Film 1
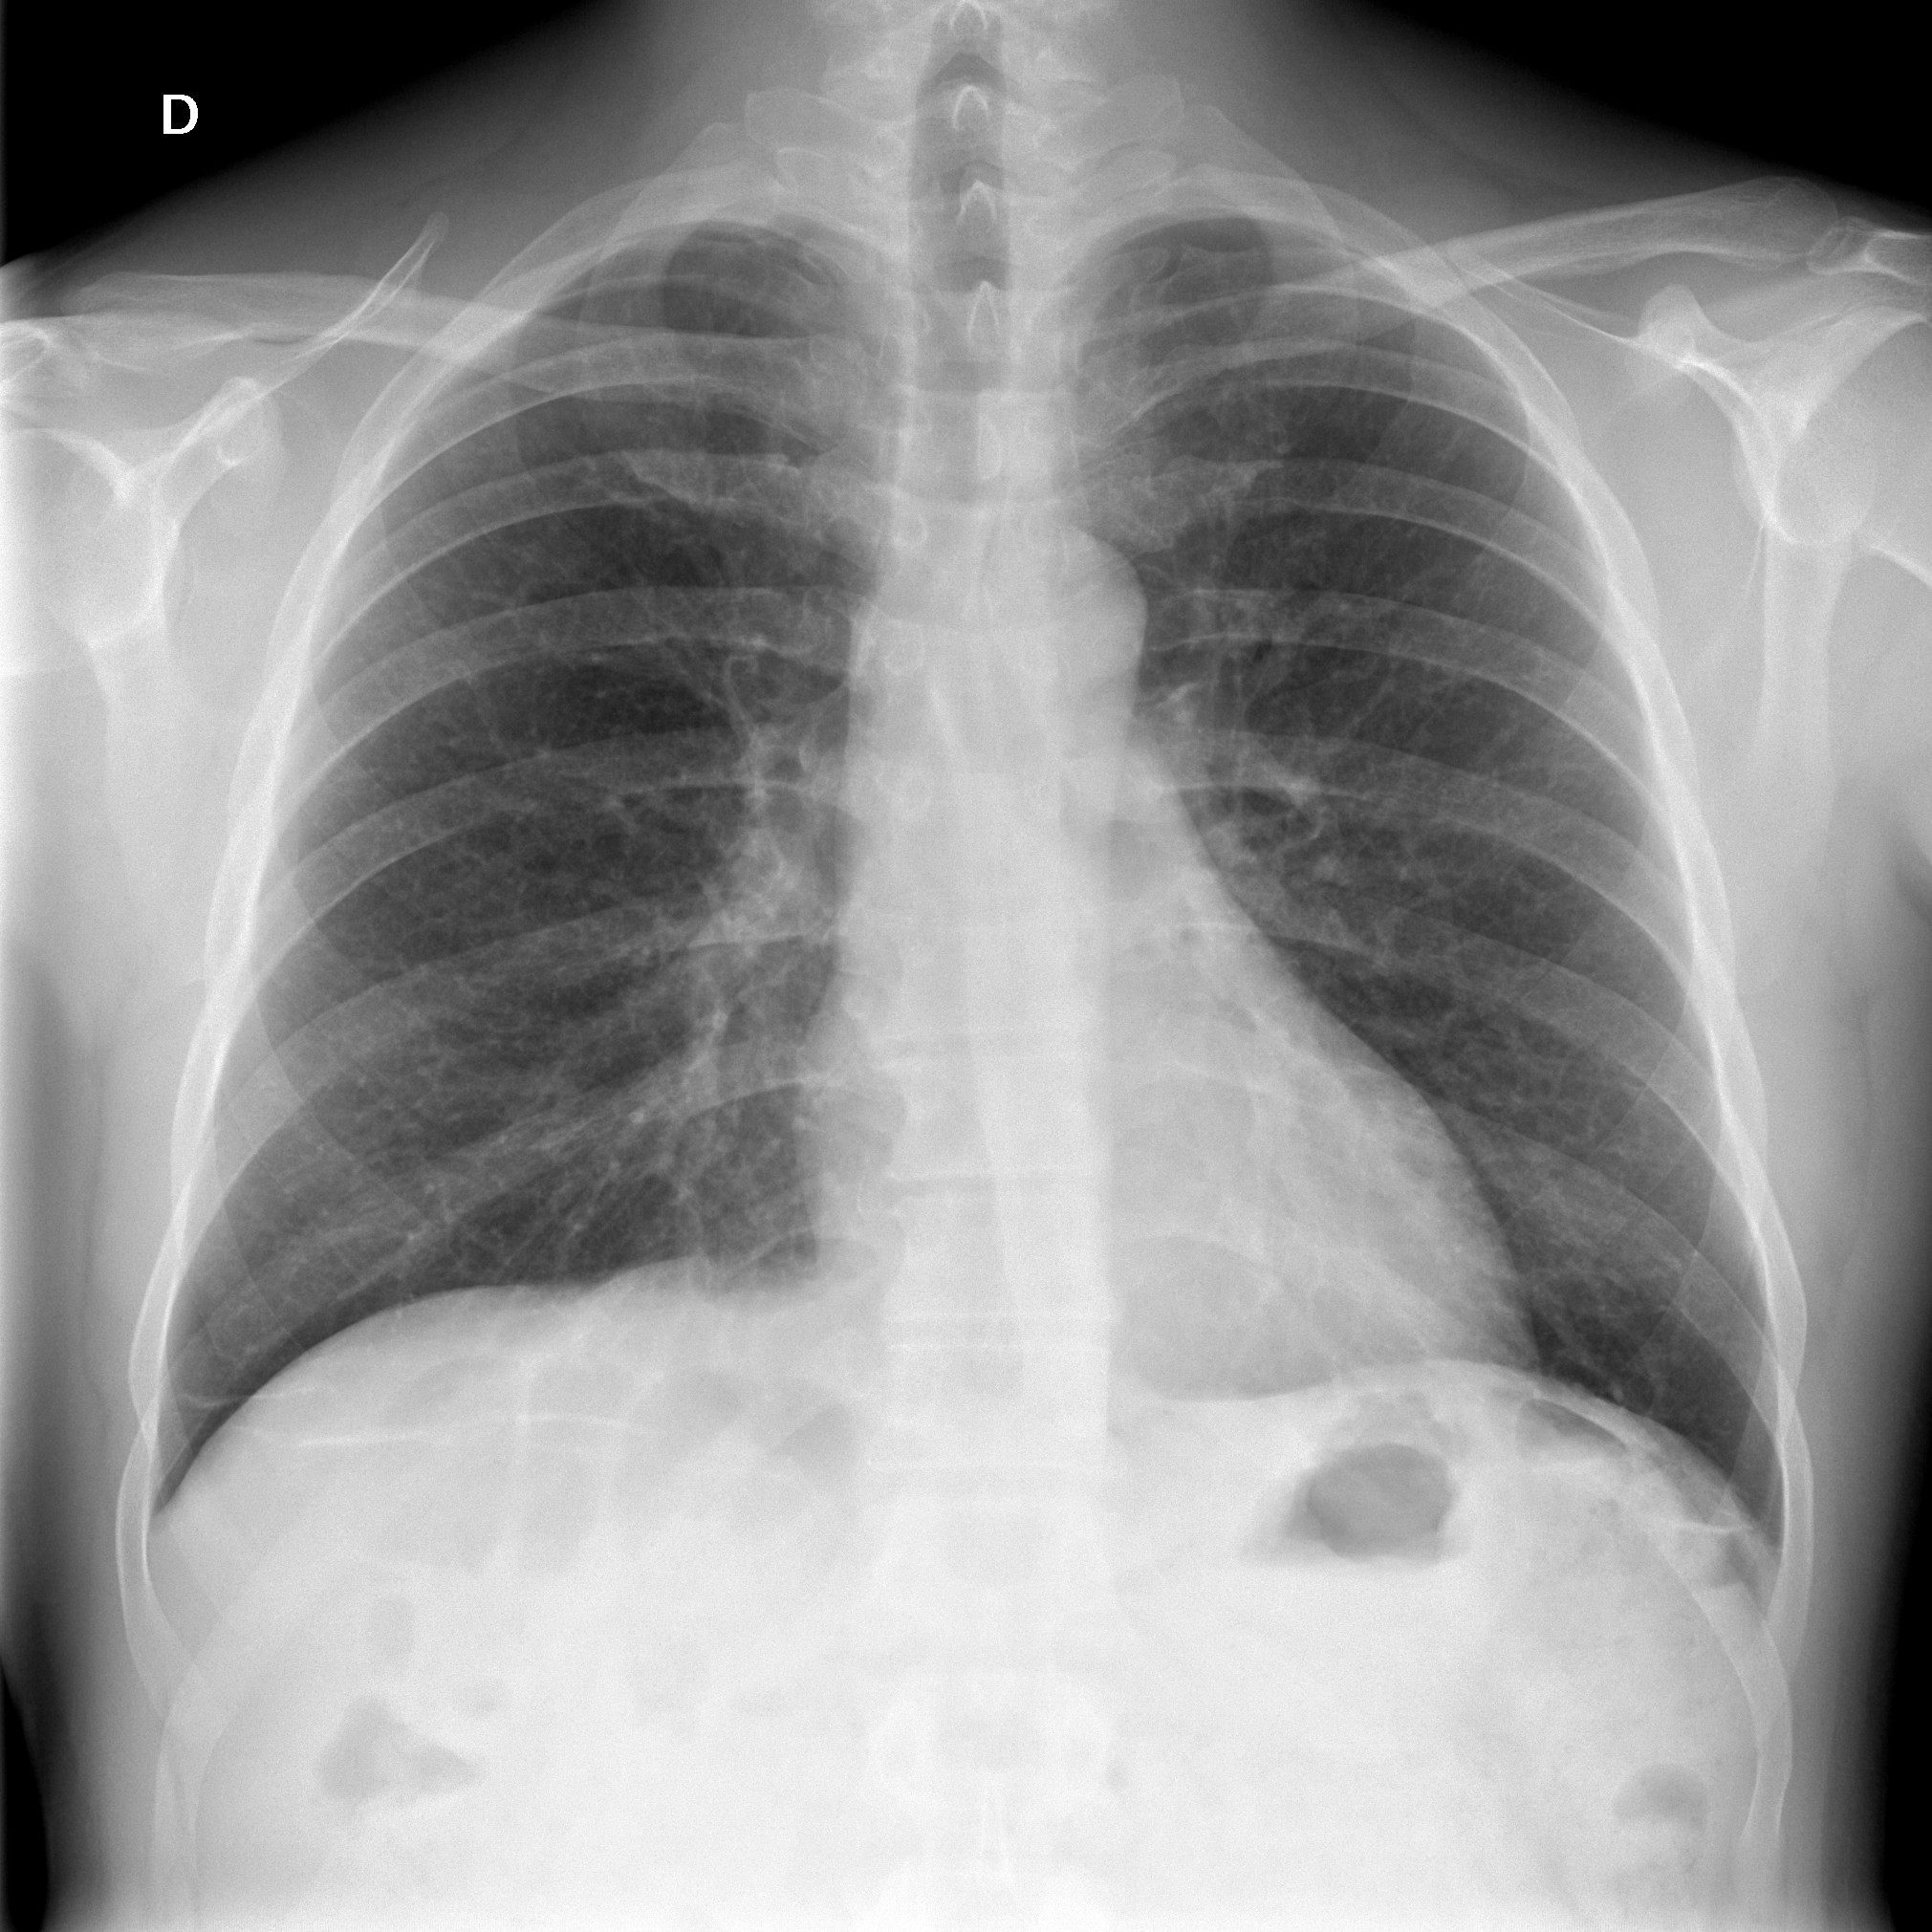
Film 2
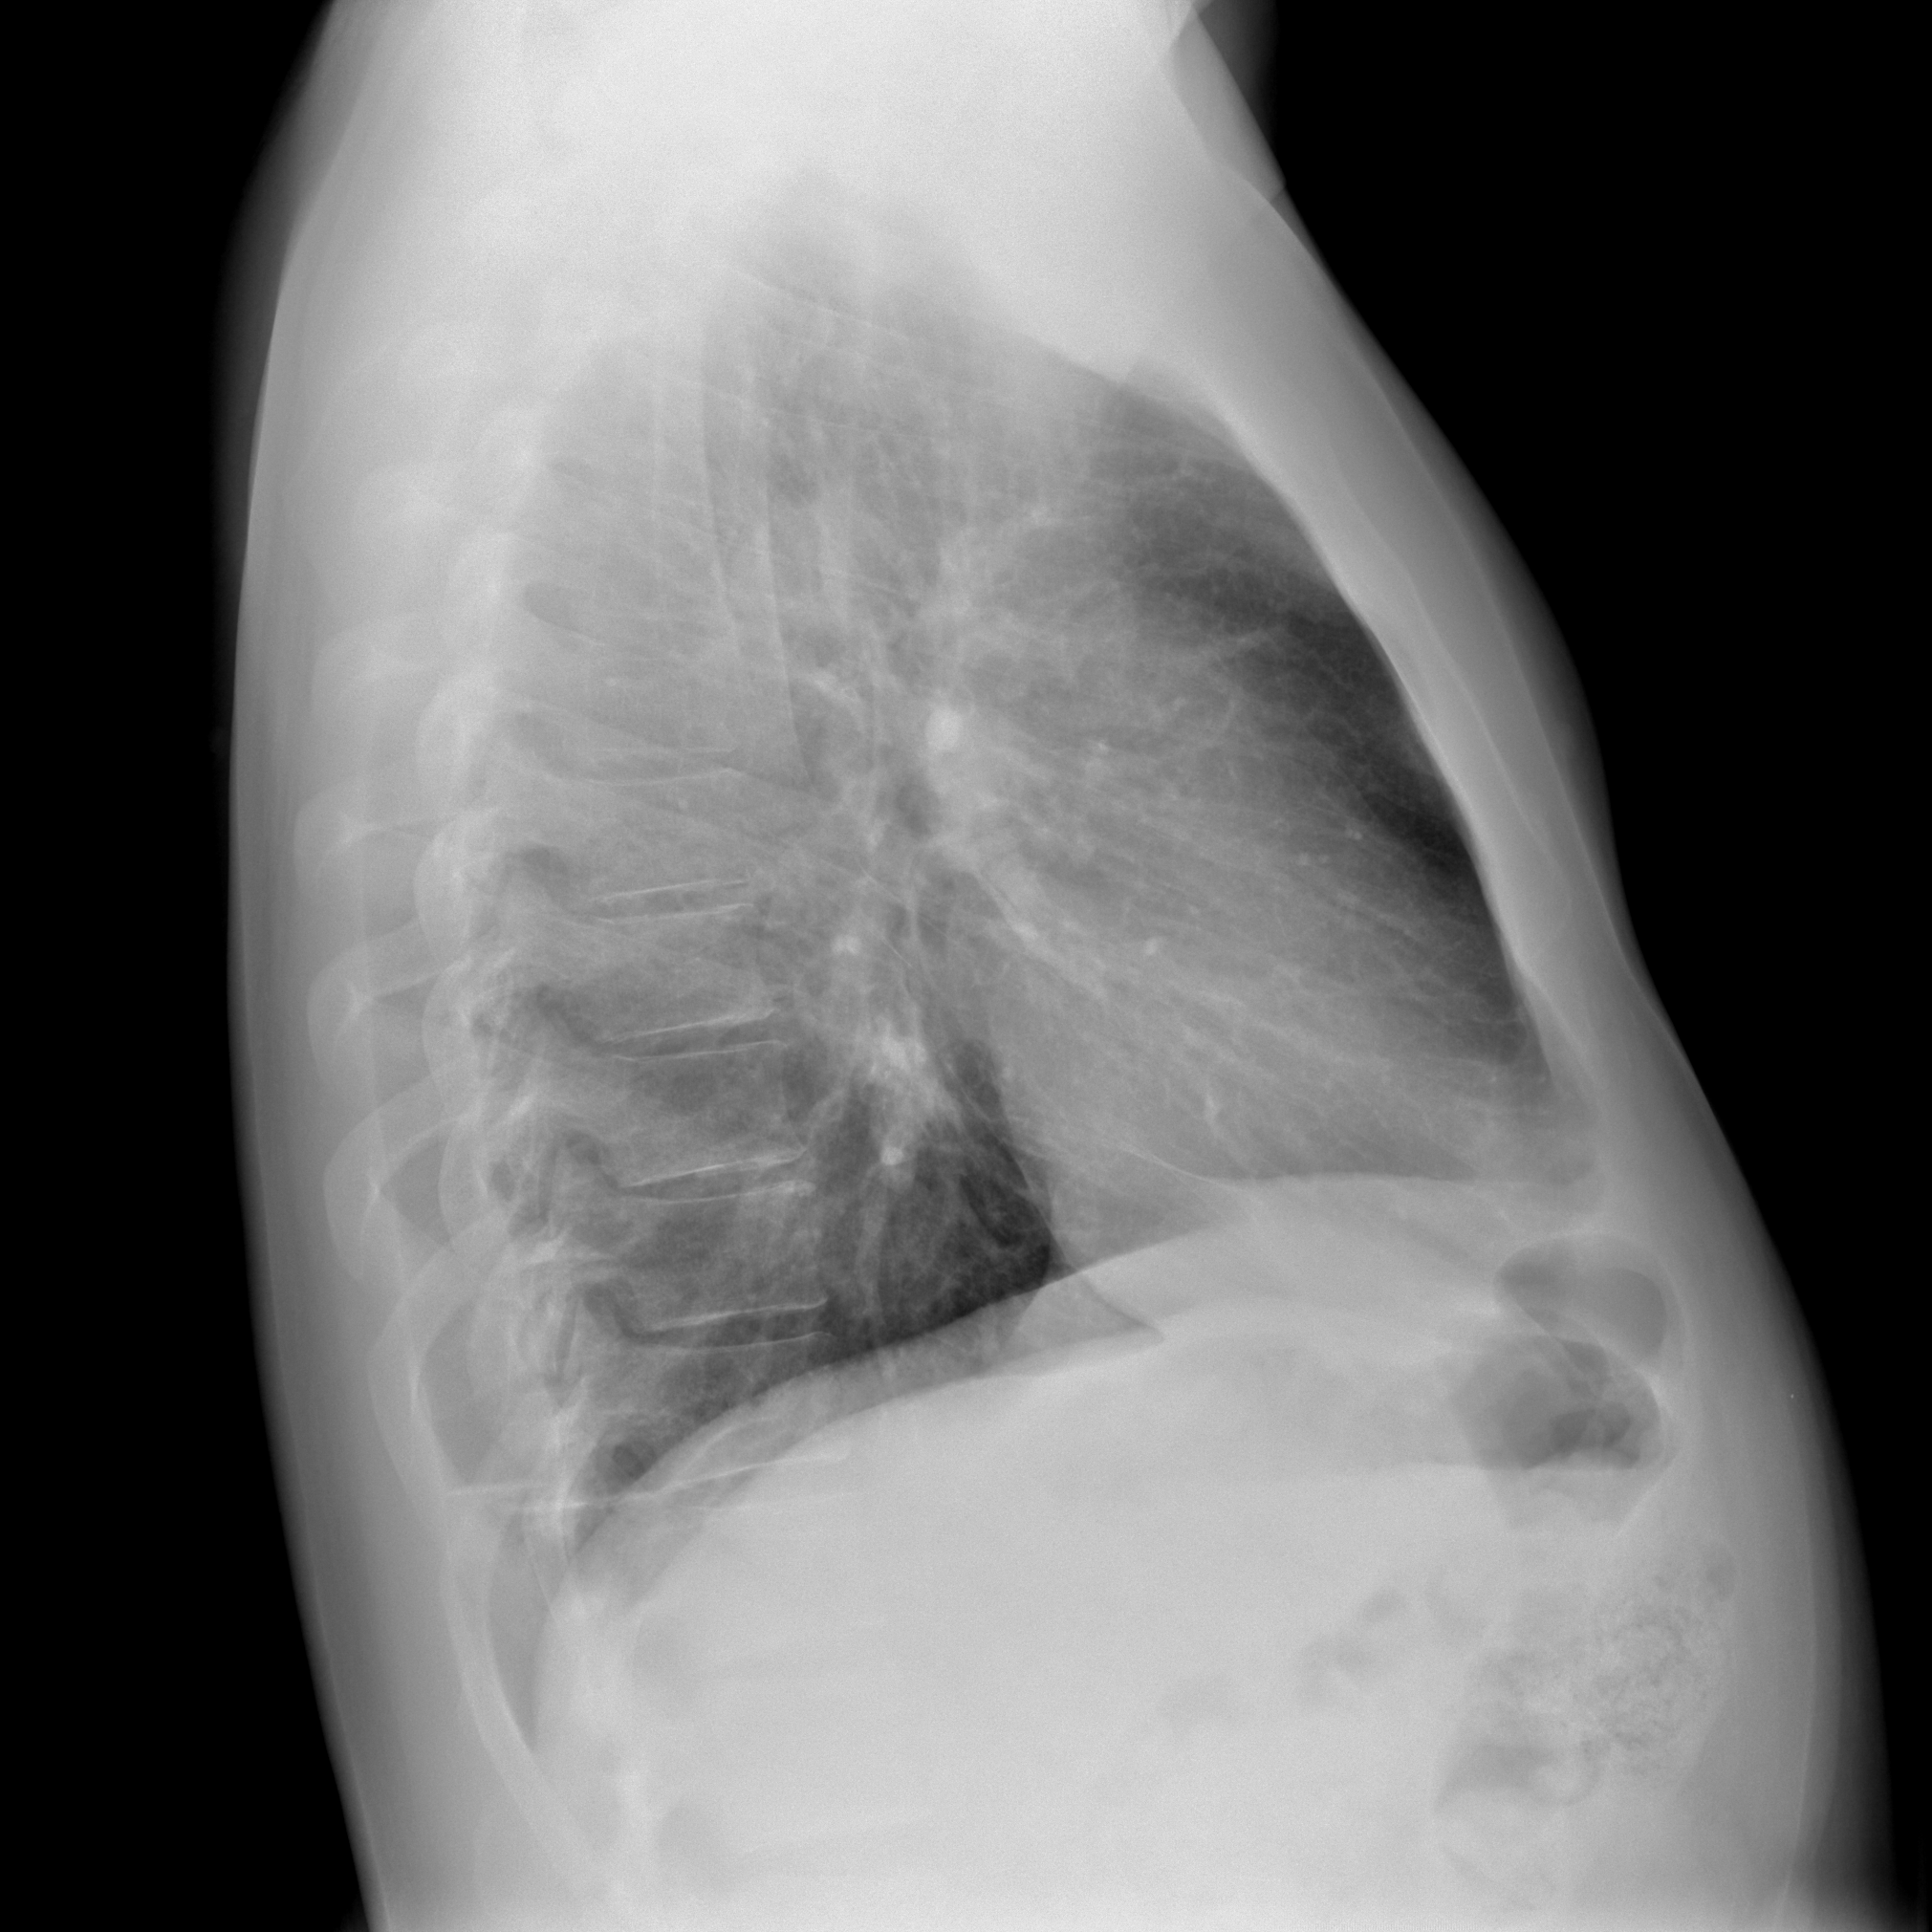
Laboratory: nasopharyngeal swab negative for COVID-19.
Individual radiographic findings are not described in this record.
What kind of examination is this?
Examination: chest radiography. Views: PA (Film 1), lateral (Film 2).
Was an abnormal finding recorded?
No. No apparent lung pathology was recorded.